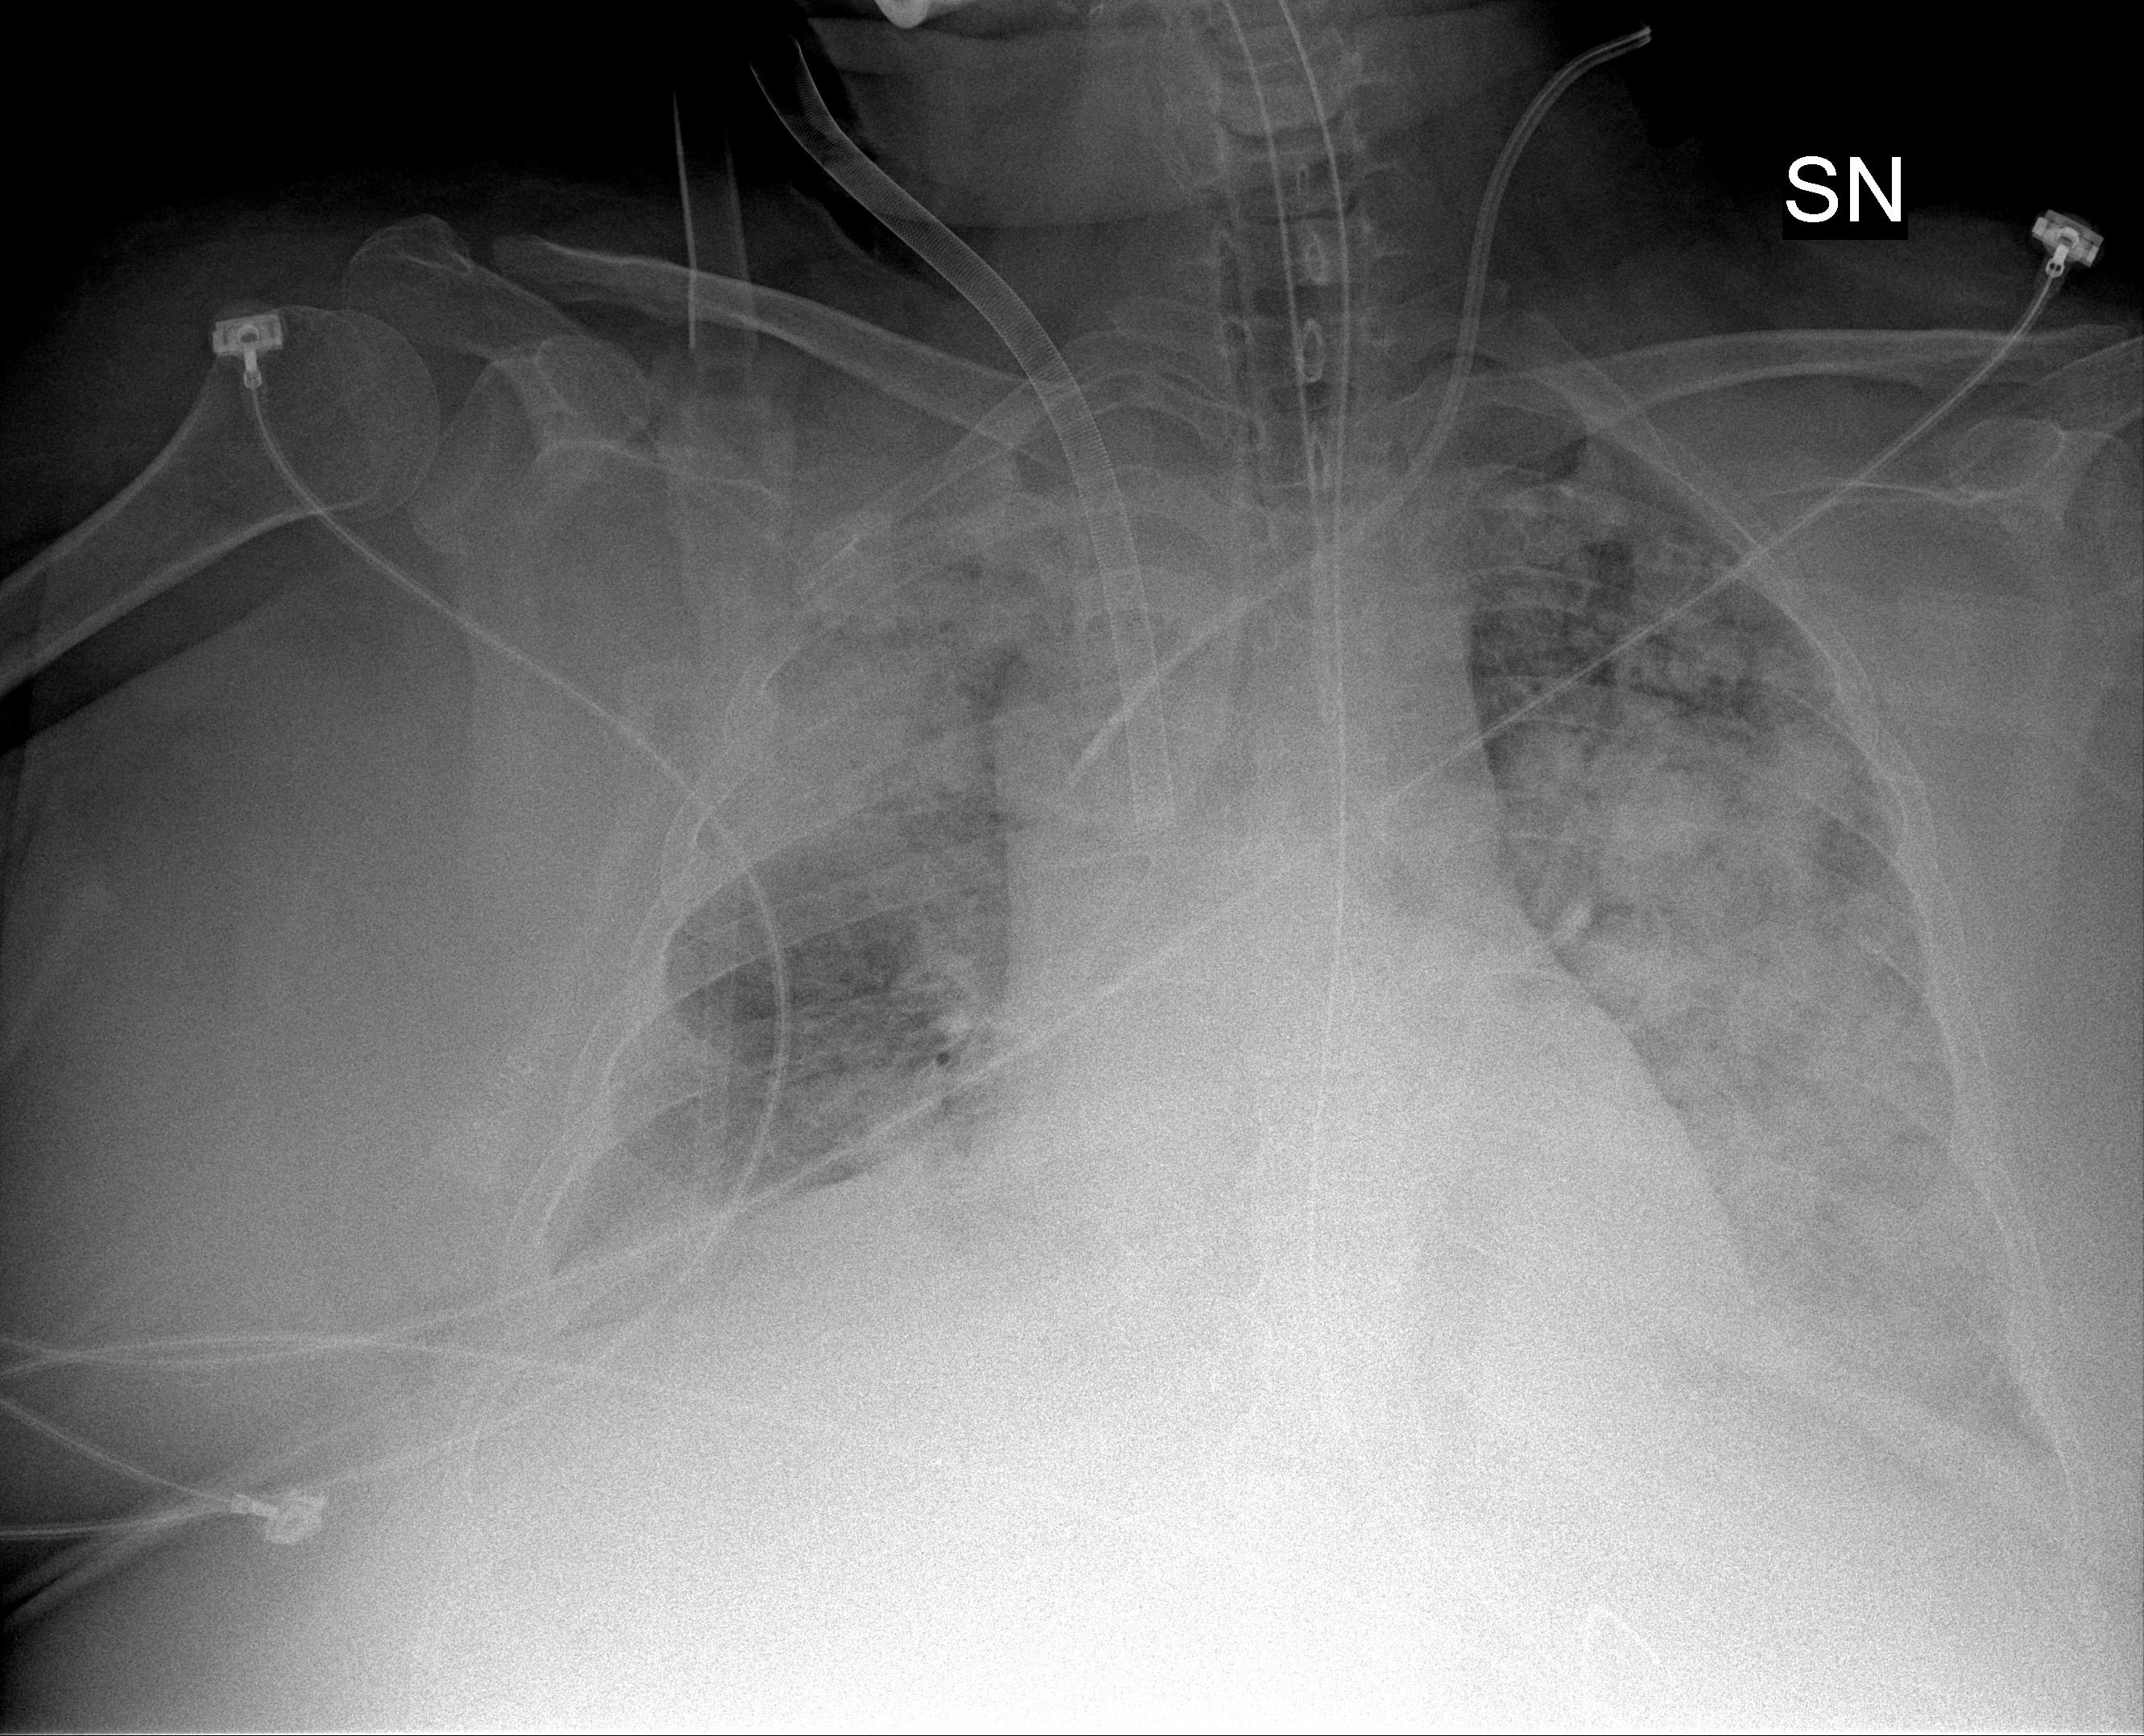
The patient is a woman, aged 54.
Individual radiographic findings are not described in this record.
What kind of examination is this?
Radiograph of the thorax.
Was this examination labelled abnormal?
Yes. Radiologists recorded an abnormal finding.
The nasopharyngeal swab was positive for SARS-CoV-2.